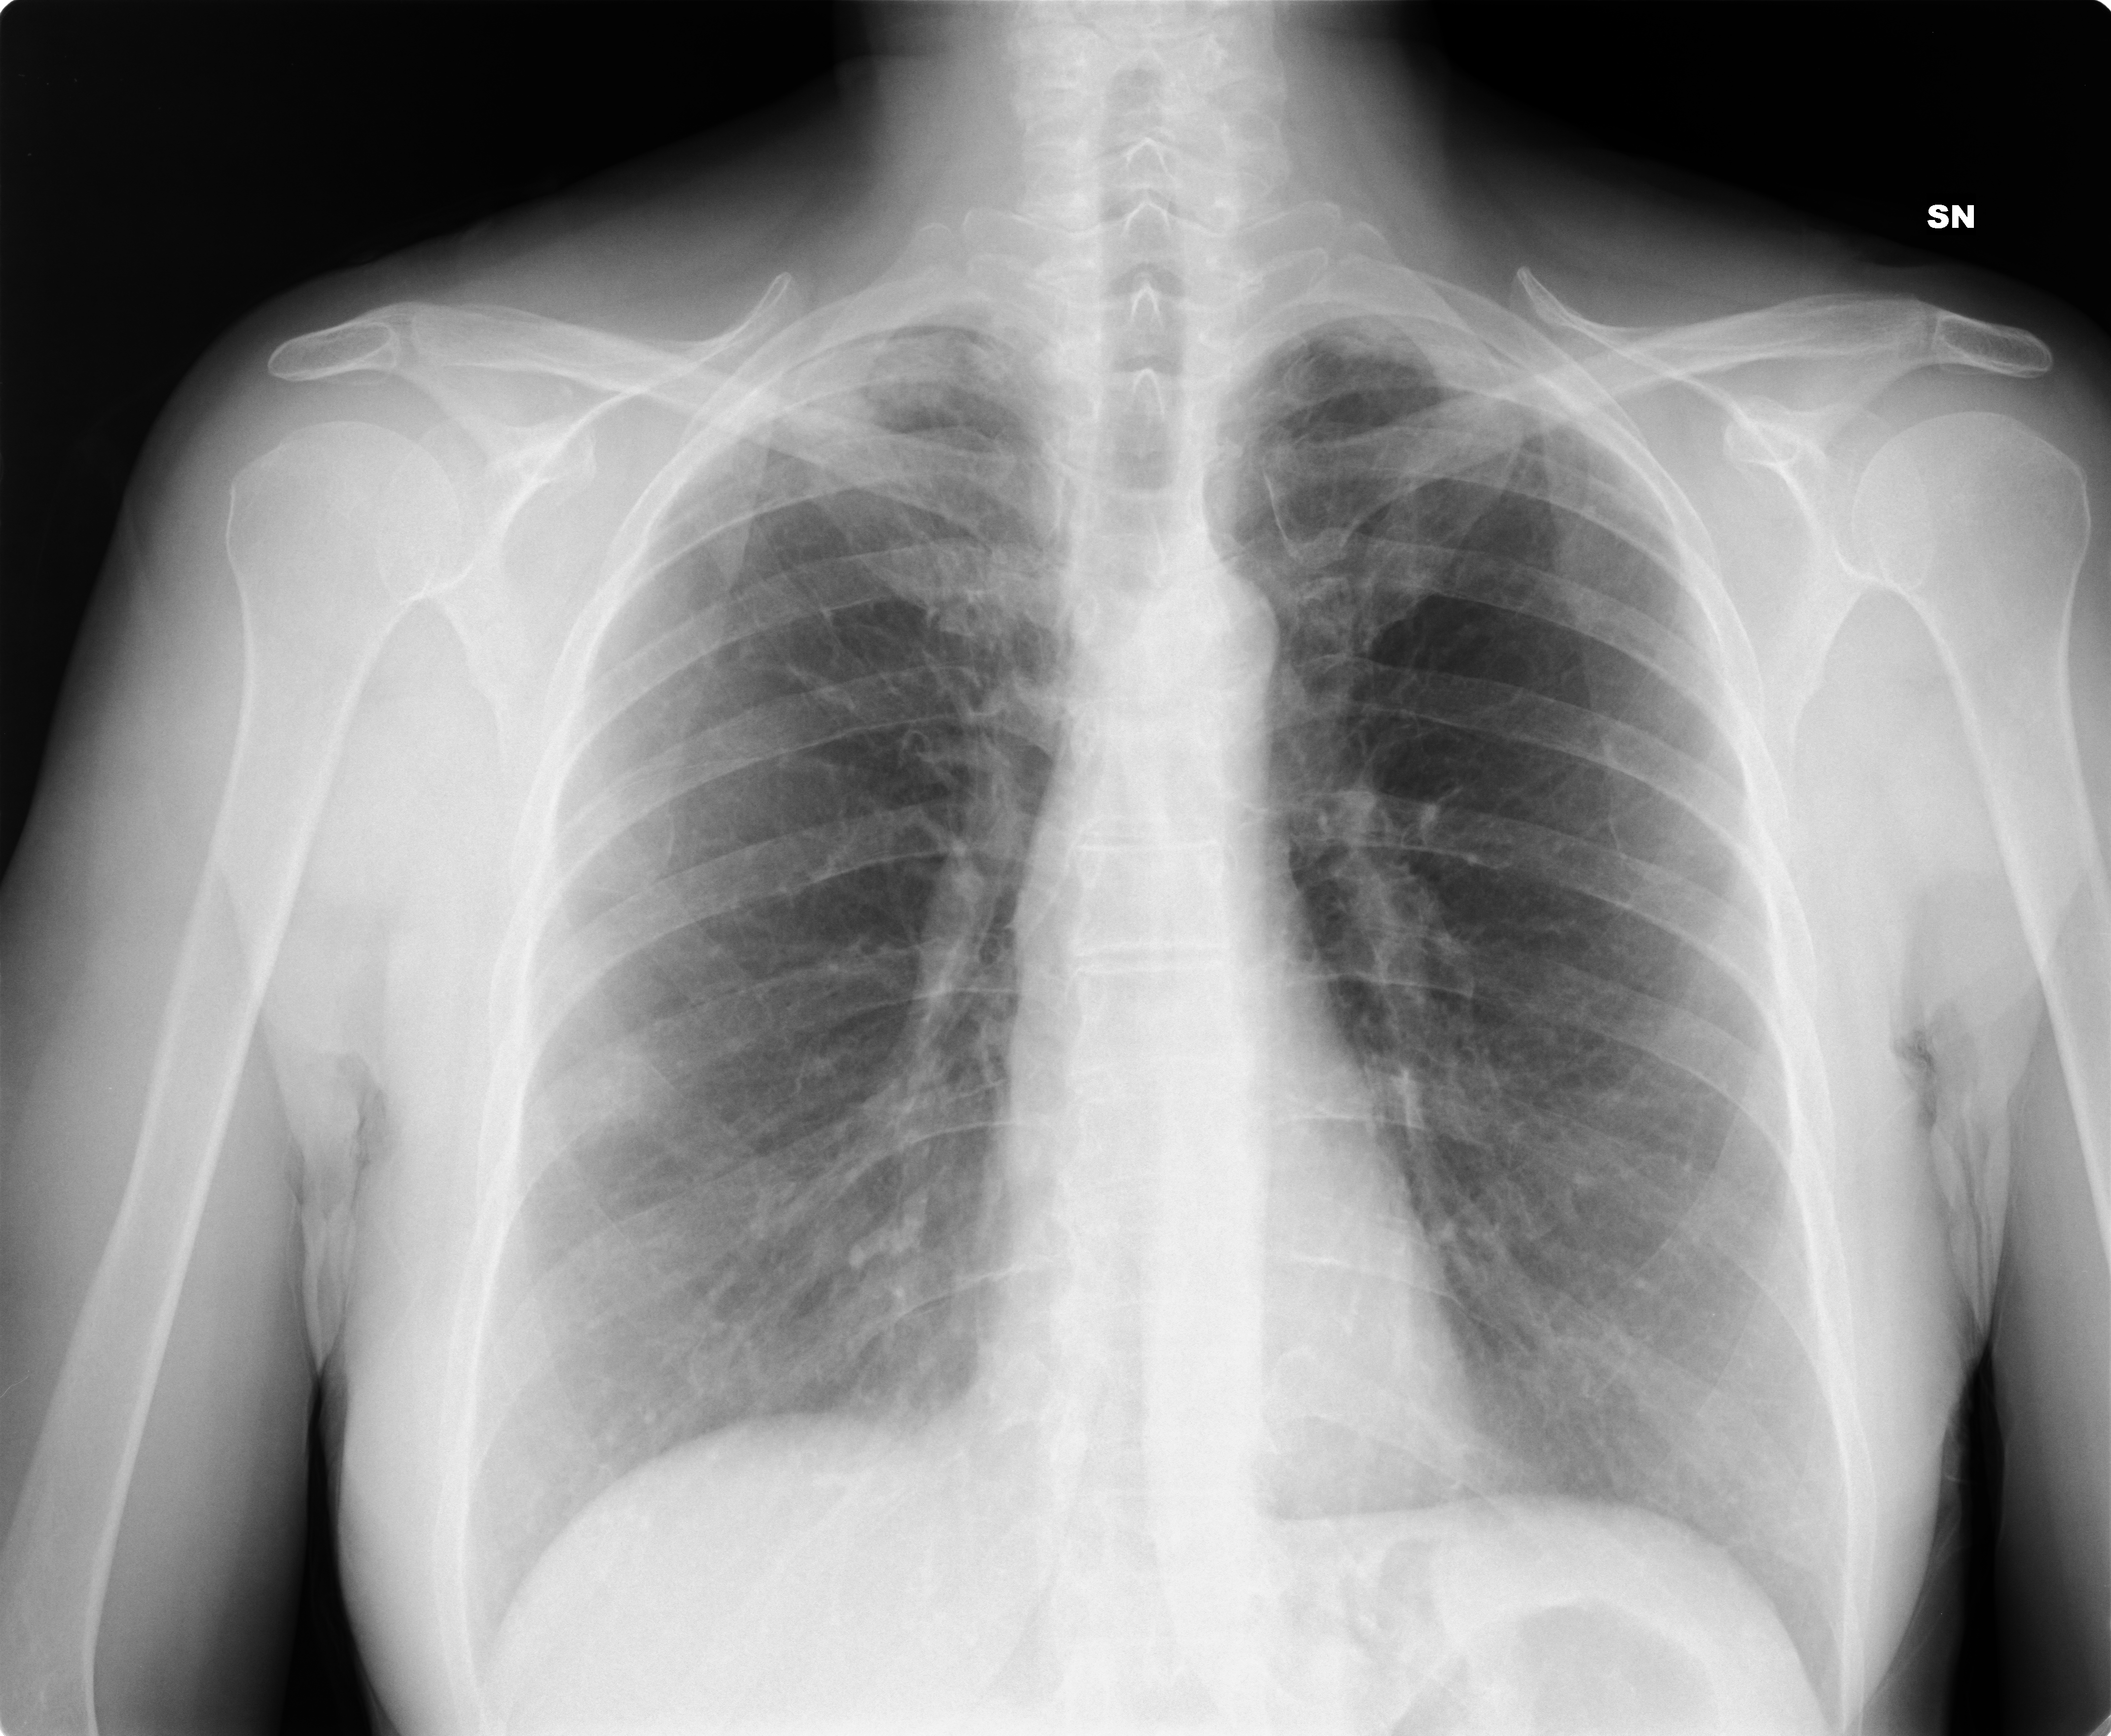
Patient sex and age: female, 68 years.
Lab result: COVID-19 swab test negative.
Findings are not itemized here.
This is a radiograph of the chest.
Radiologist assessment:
Abnormal finding present.